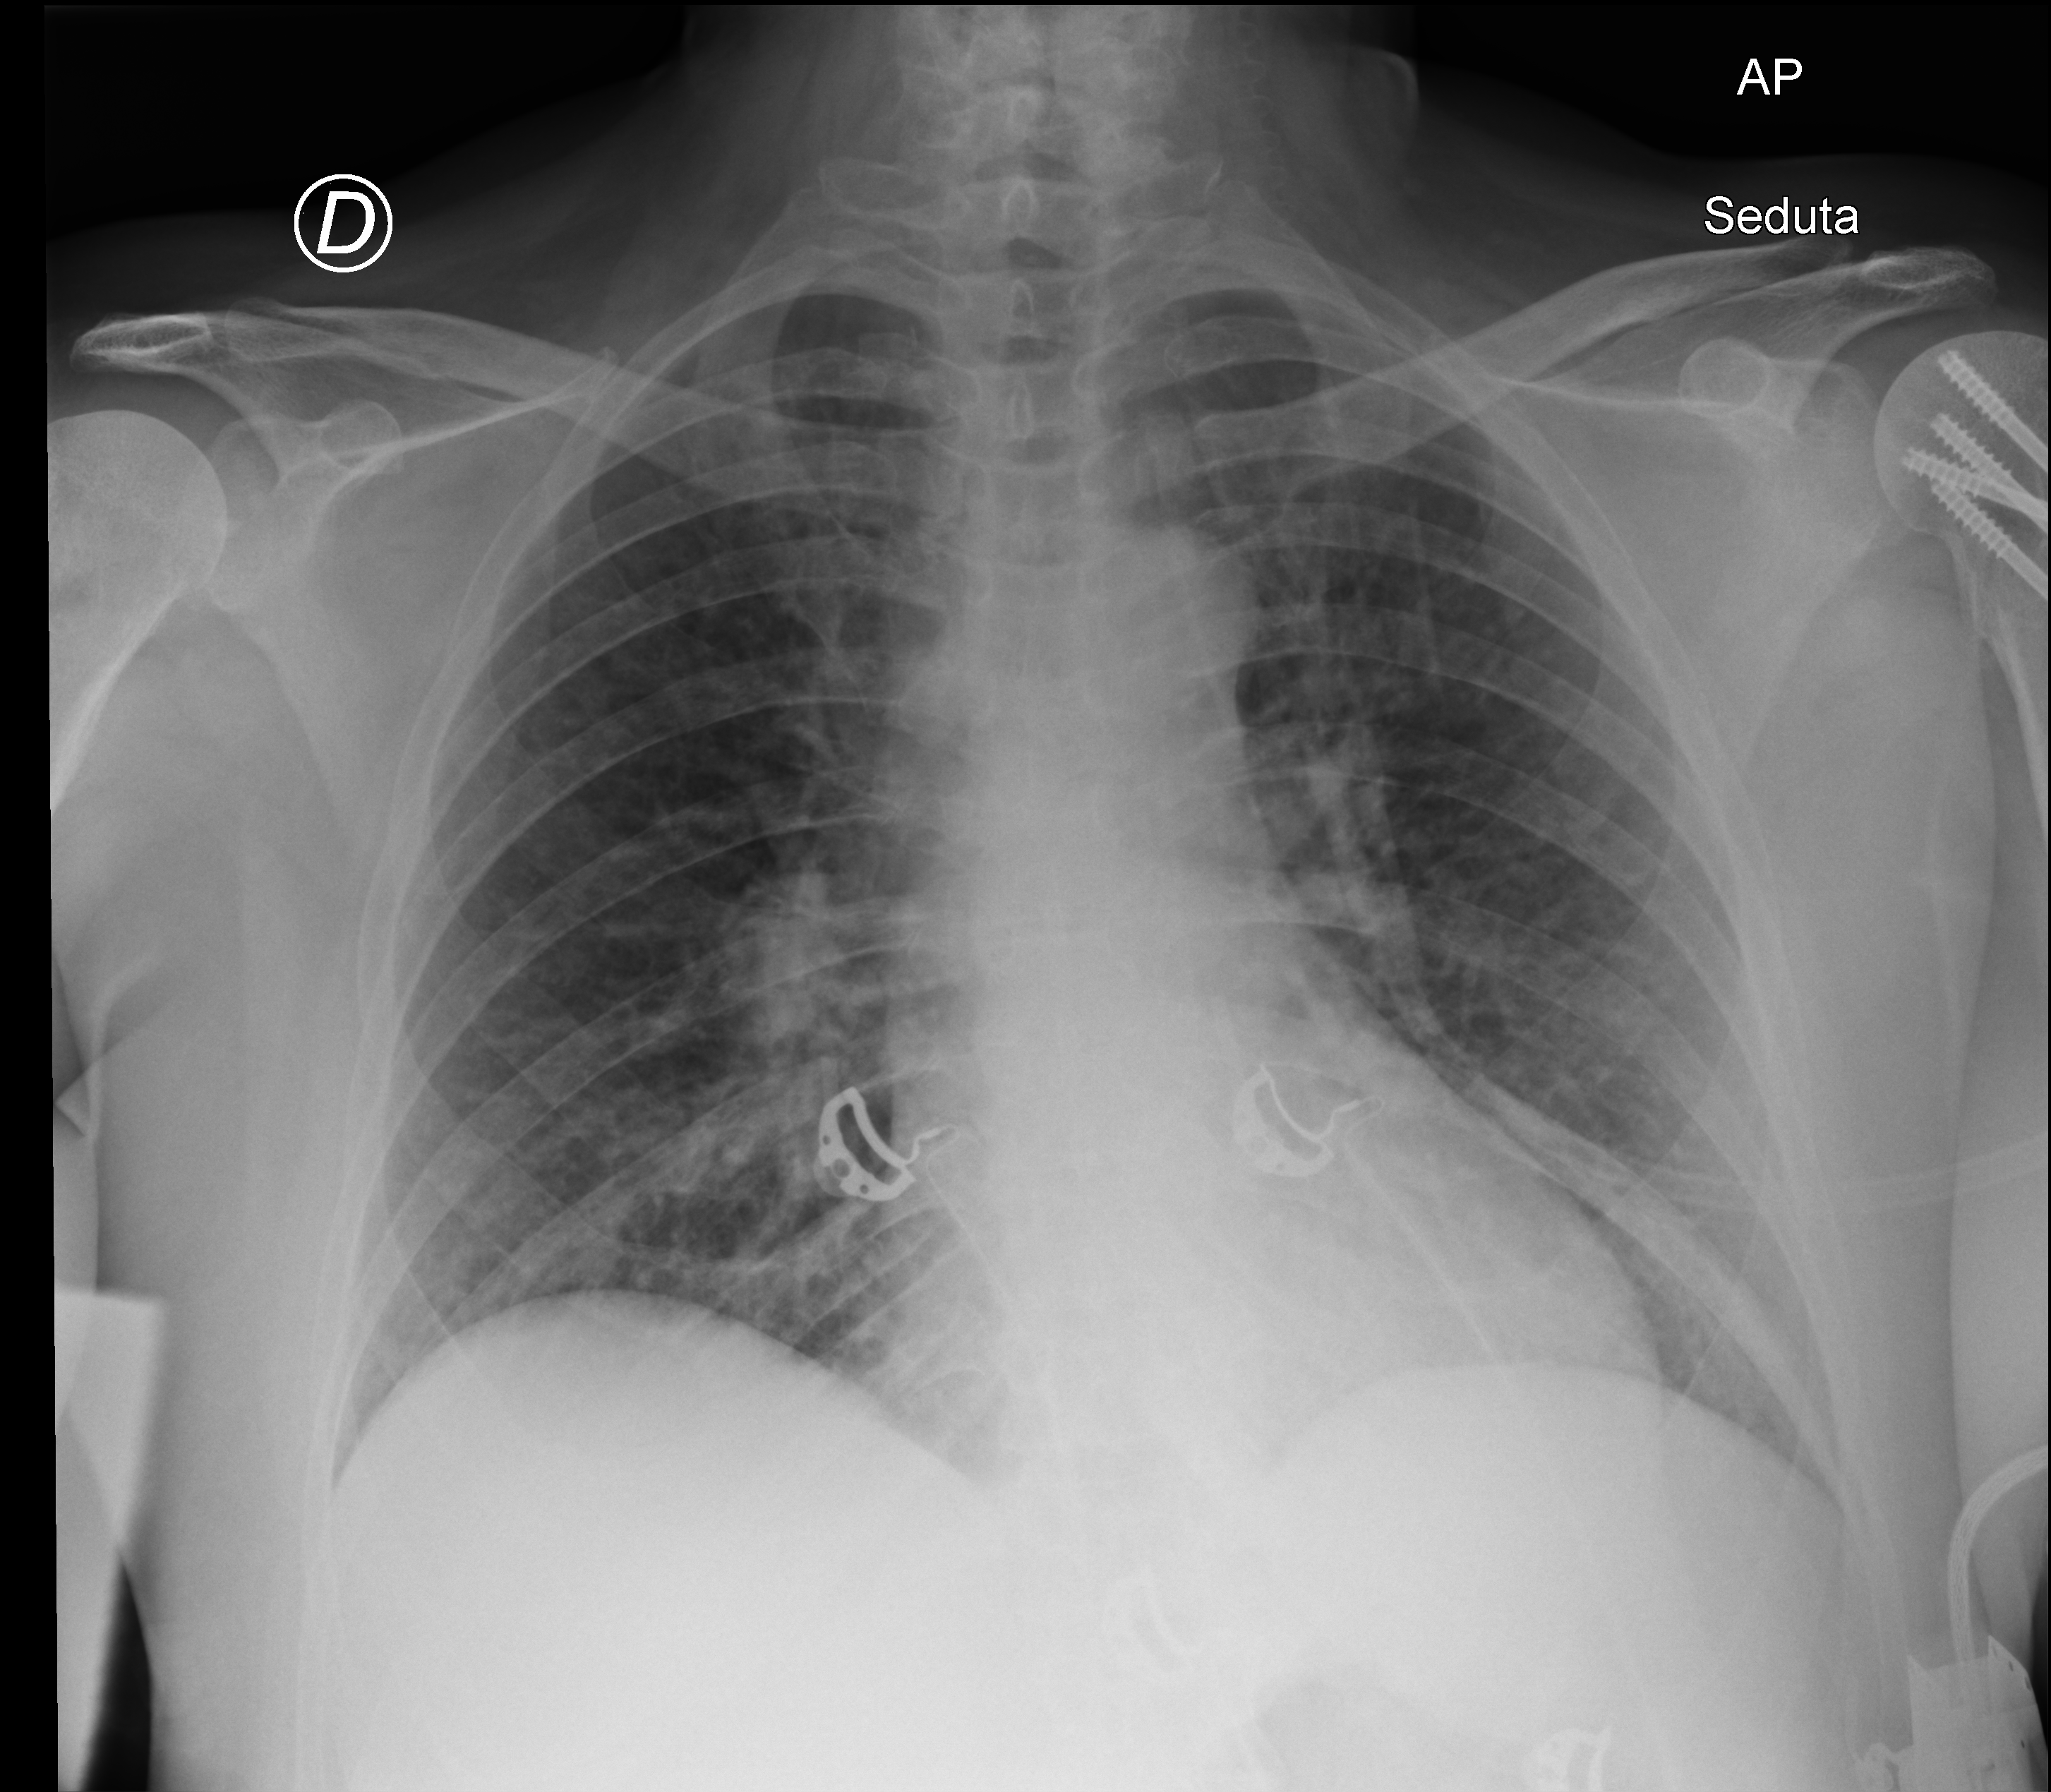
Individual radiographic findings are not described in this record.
{"exam": "CXR", "projection": "AP", "covid19_swab": "negative (virus not detected)", "recorded_assessment": "no apparent lung abnormality"}